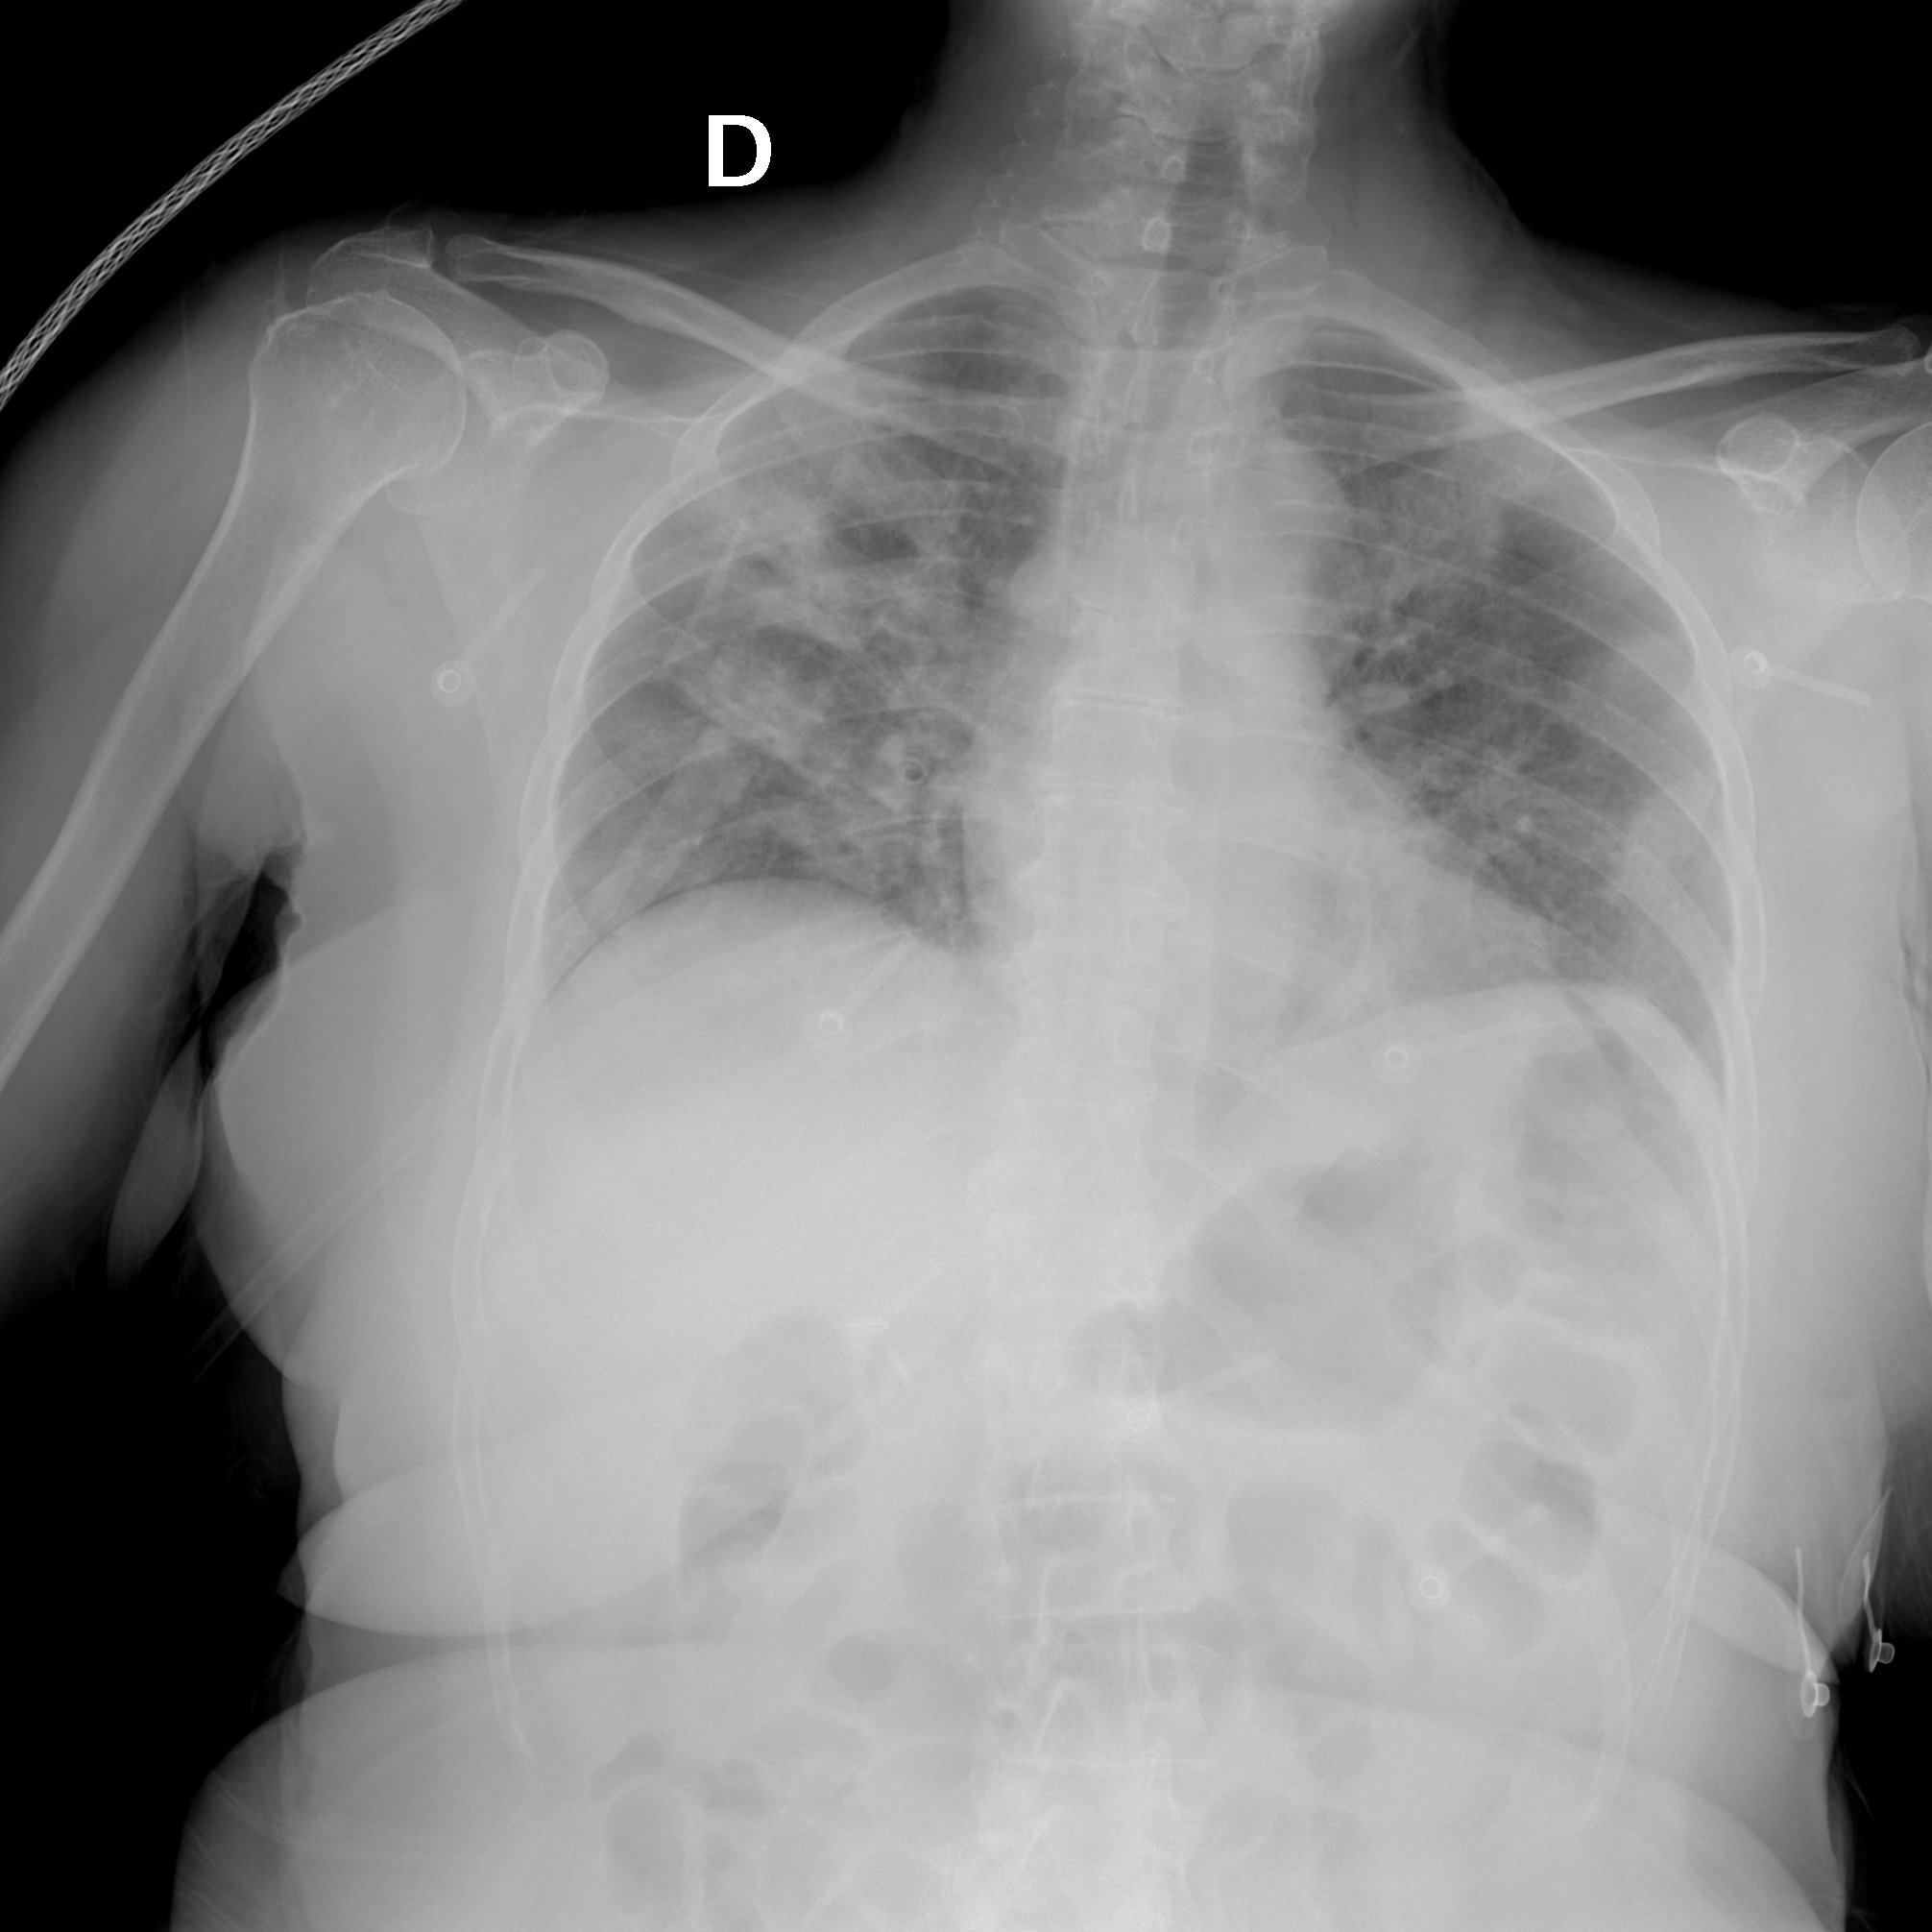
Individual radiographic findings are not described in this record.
Radiograph of the thorax, anteroposterior (AP) projection.
SARS-CoV-2 swab:
Positive (virus detected).